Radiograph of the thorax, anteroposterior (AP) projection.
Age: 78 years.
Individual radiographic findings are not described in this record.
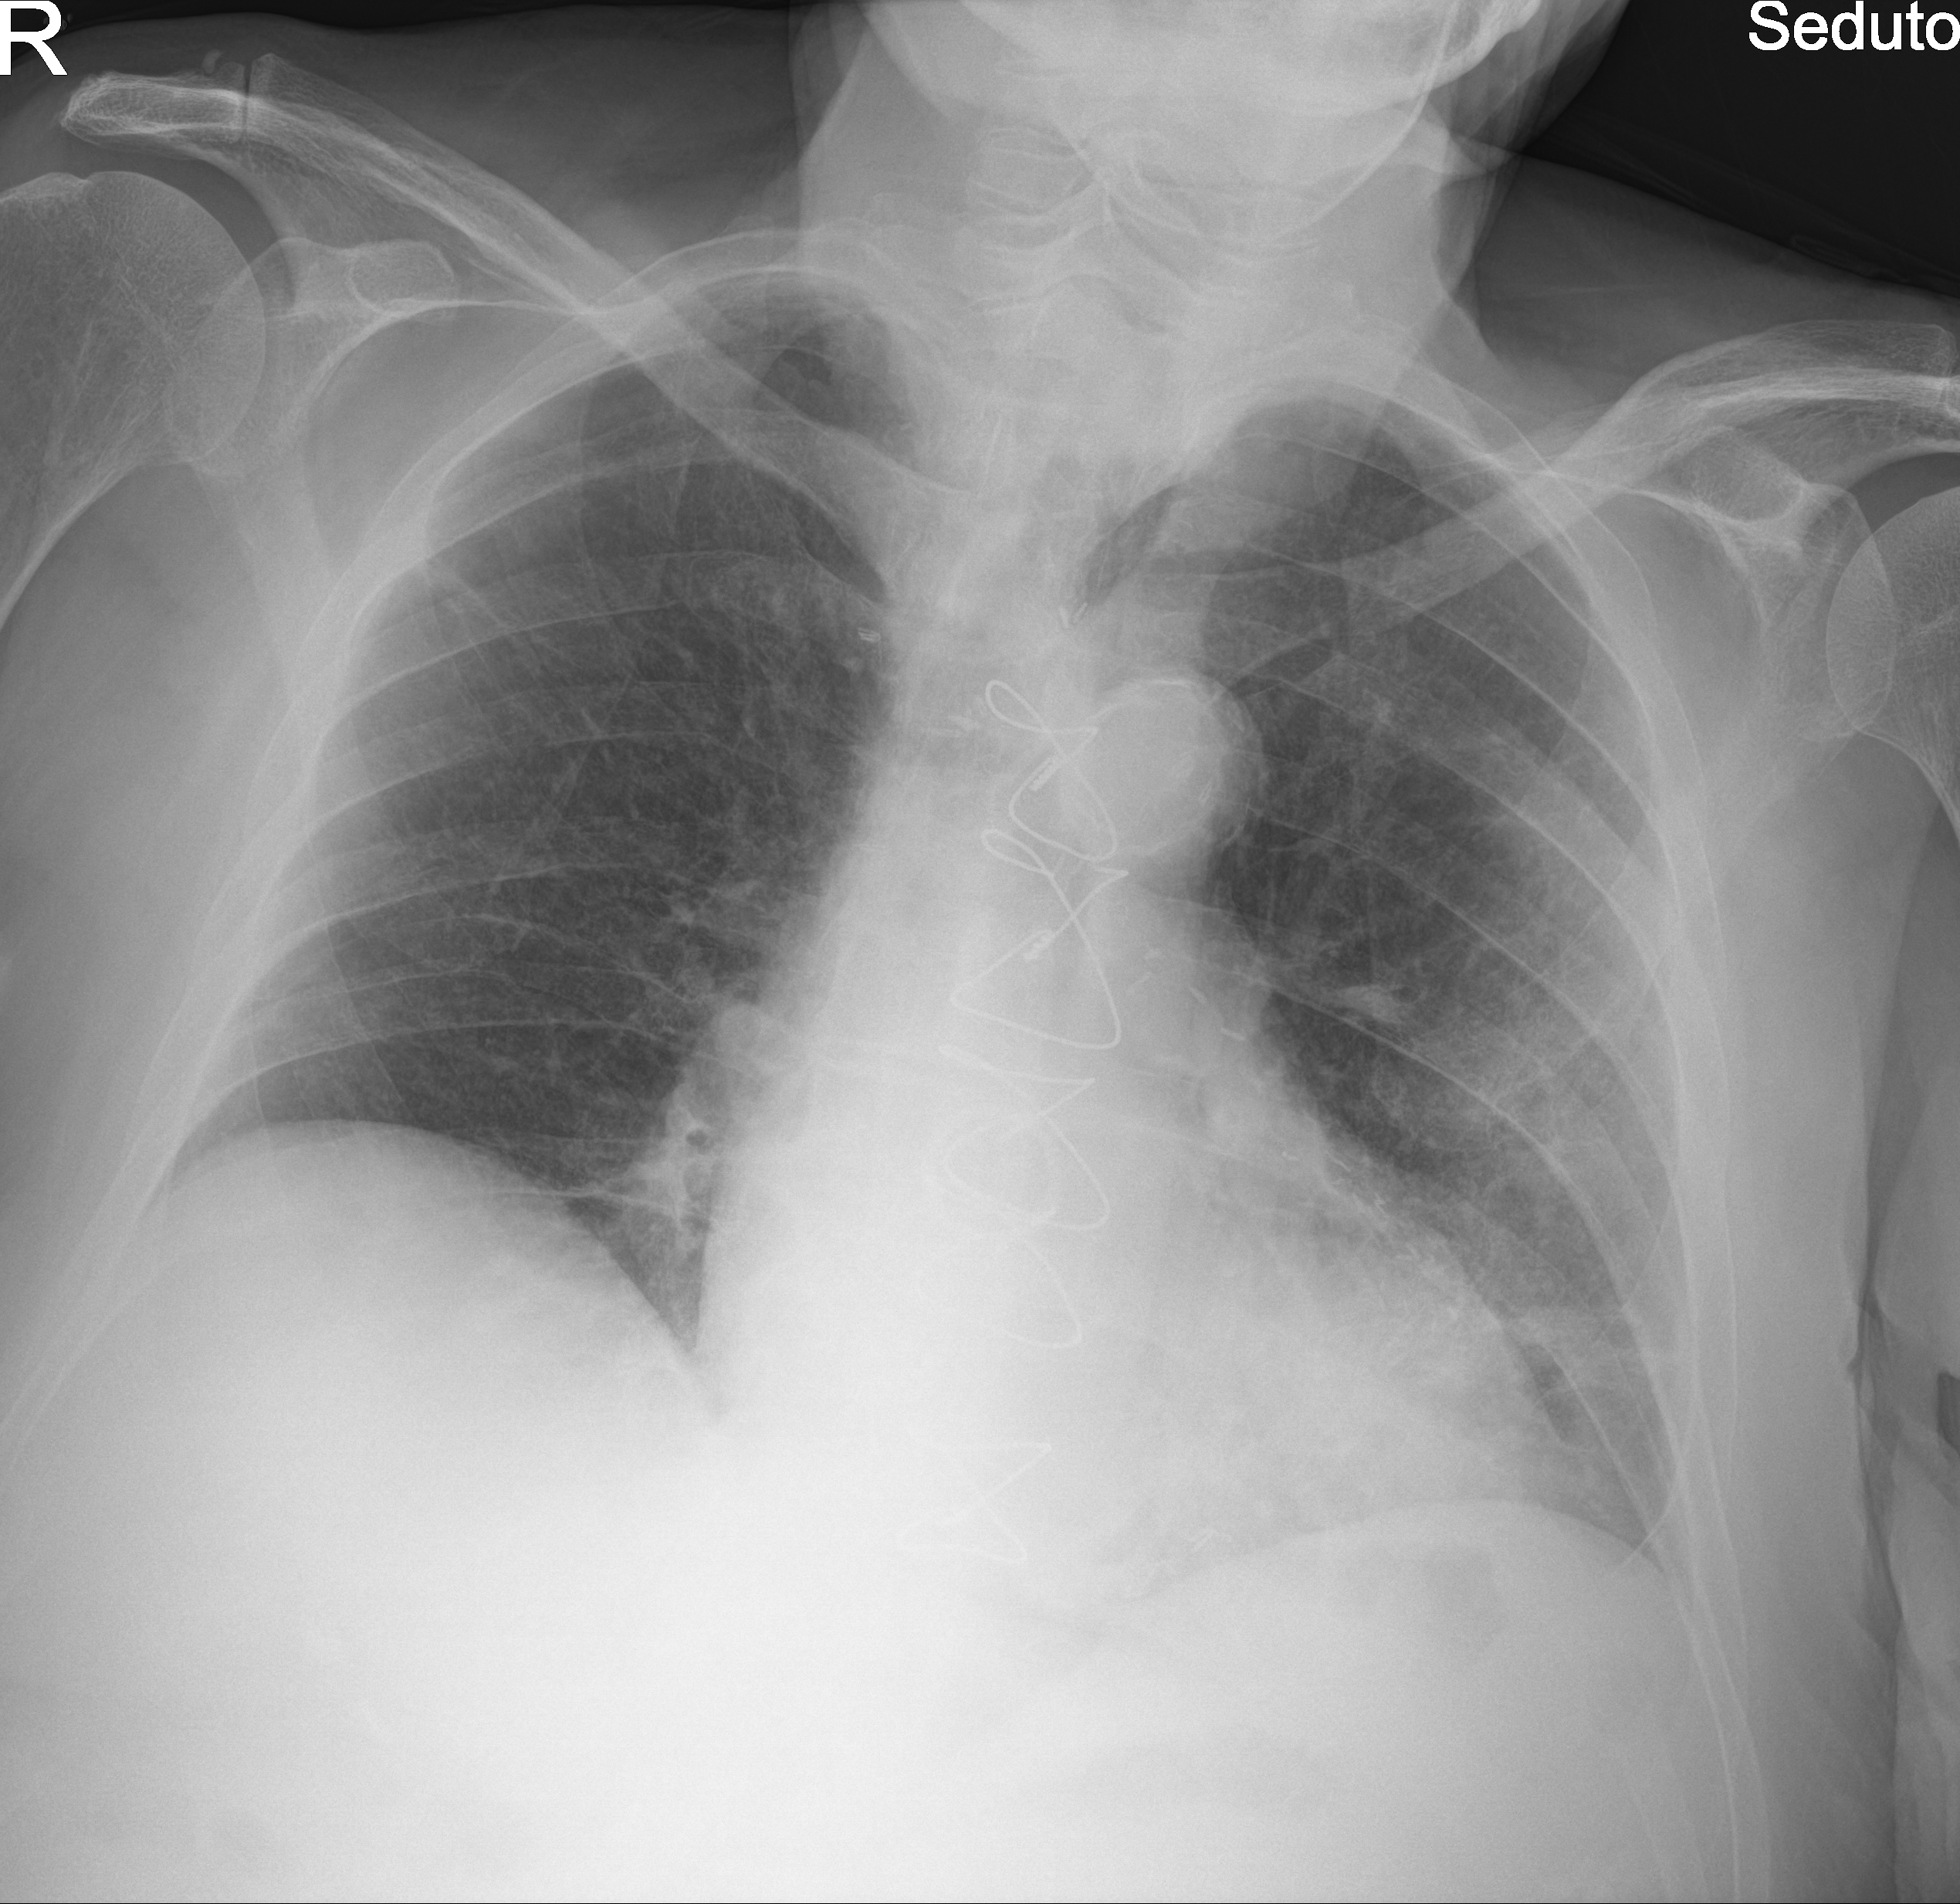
Patient sex: male
SARS-CoV-2 swab result: positive (virus detected)